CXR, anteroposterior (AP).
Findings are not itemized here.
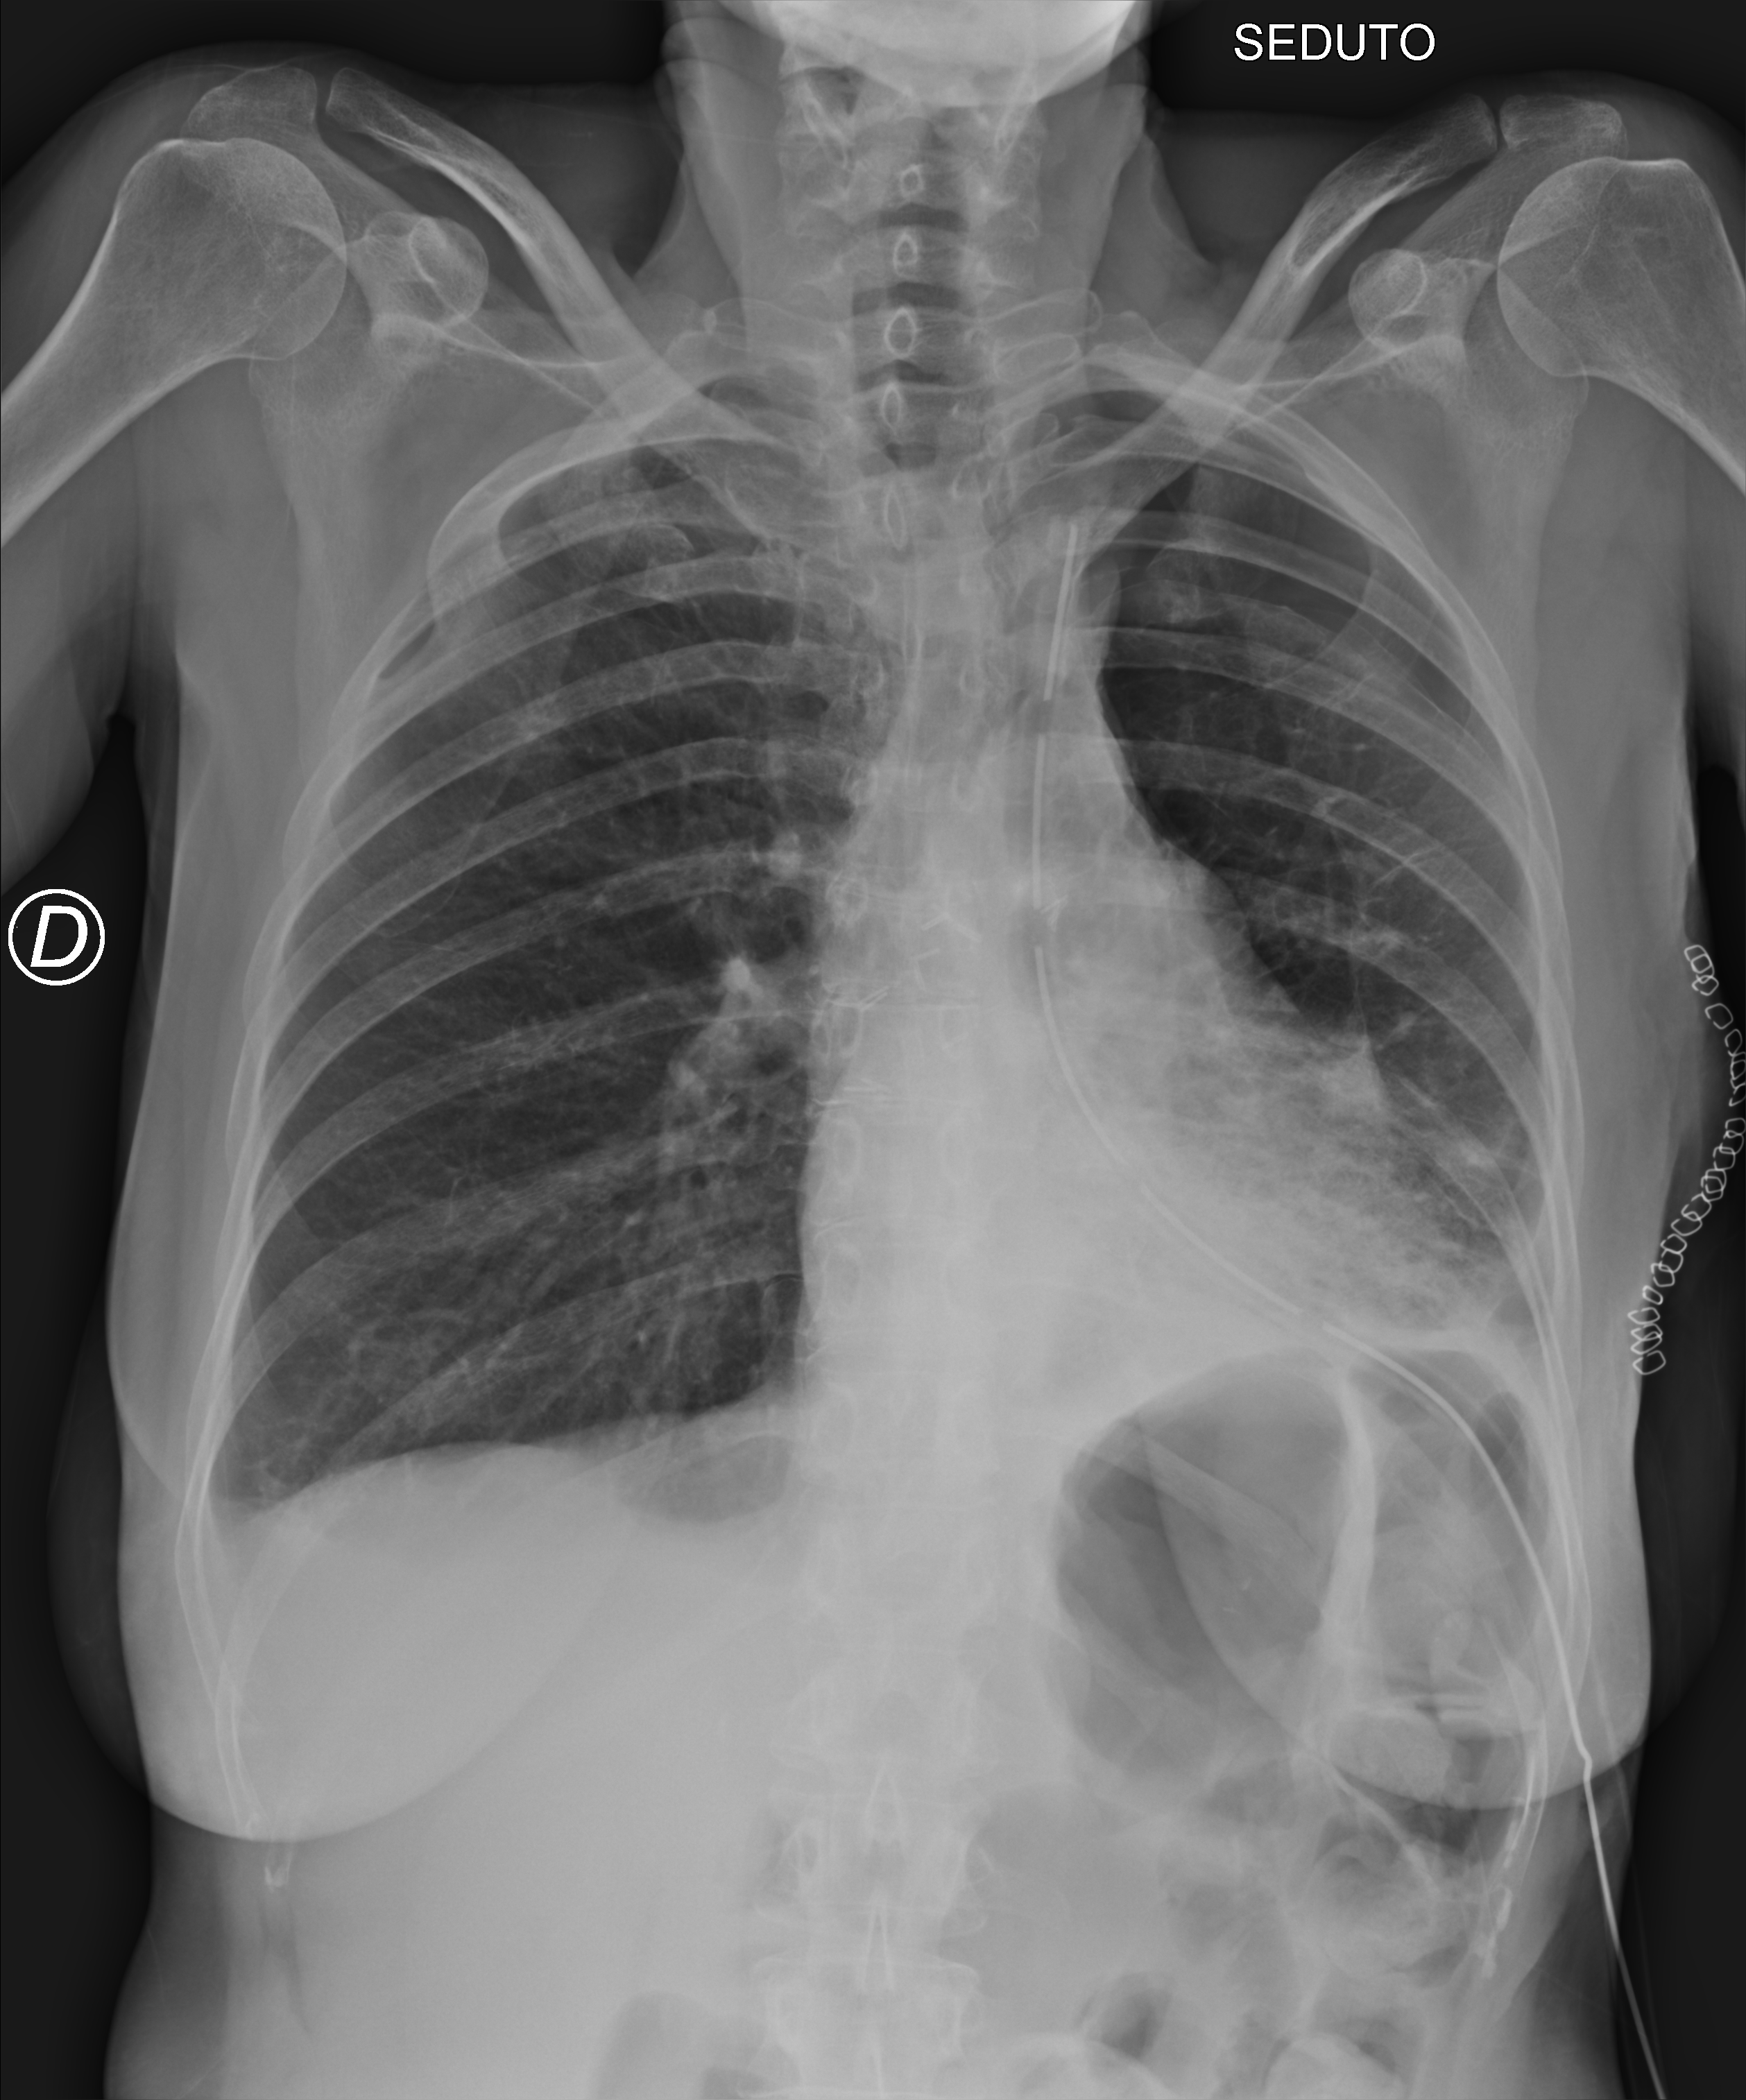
The patient tested negative for COVID-19 on a nasopharyngeal swab.
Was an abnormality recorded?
Yes. At least one radiological finding was recorded.